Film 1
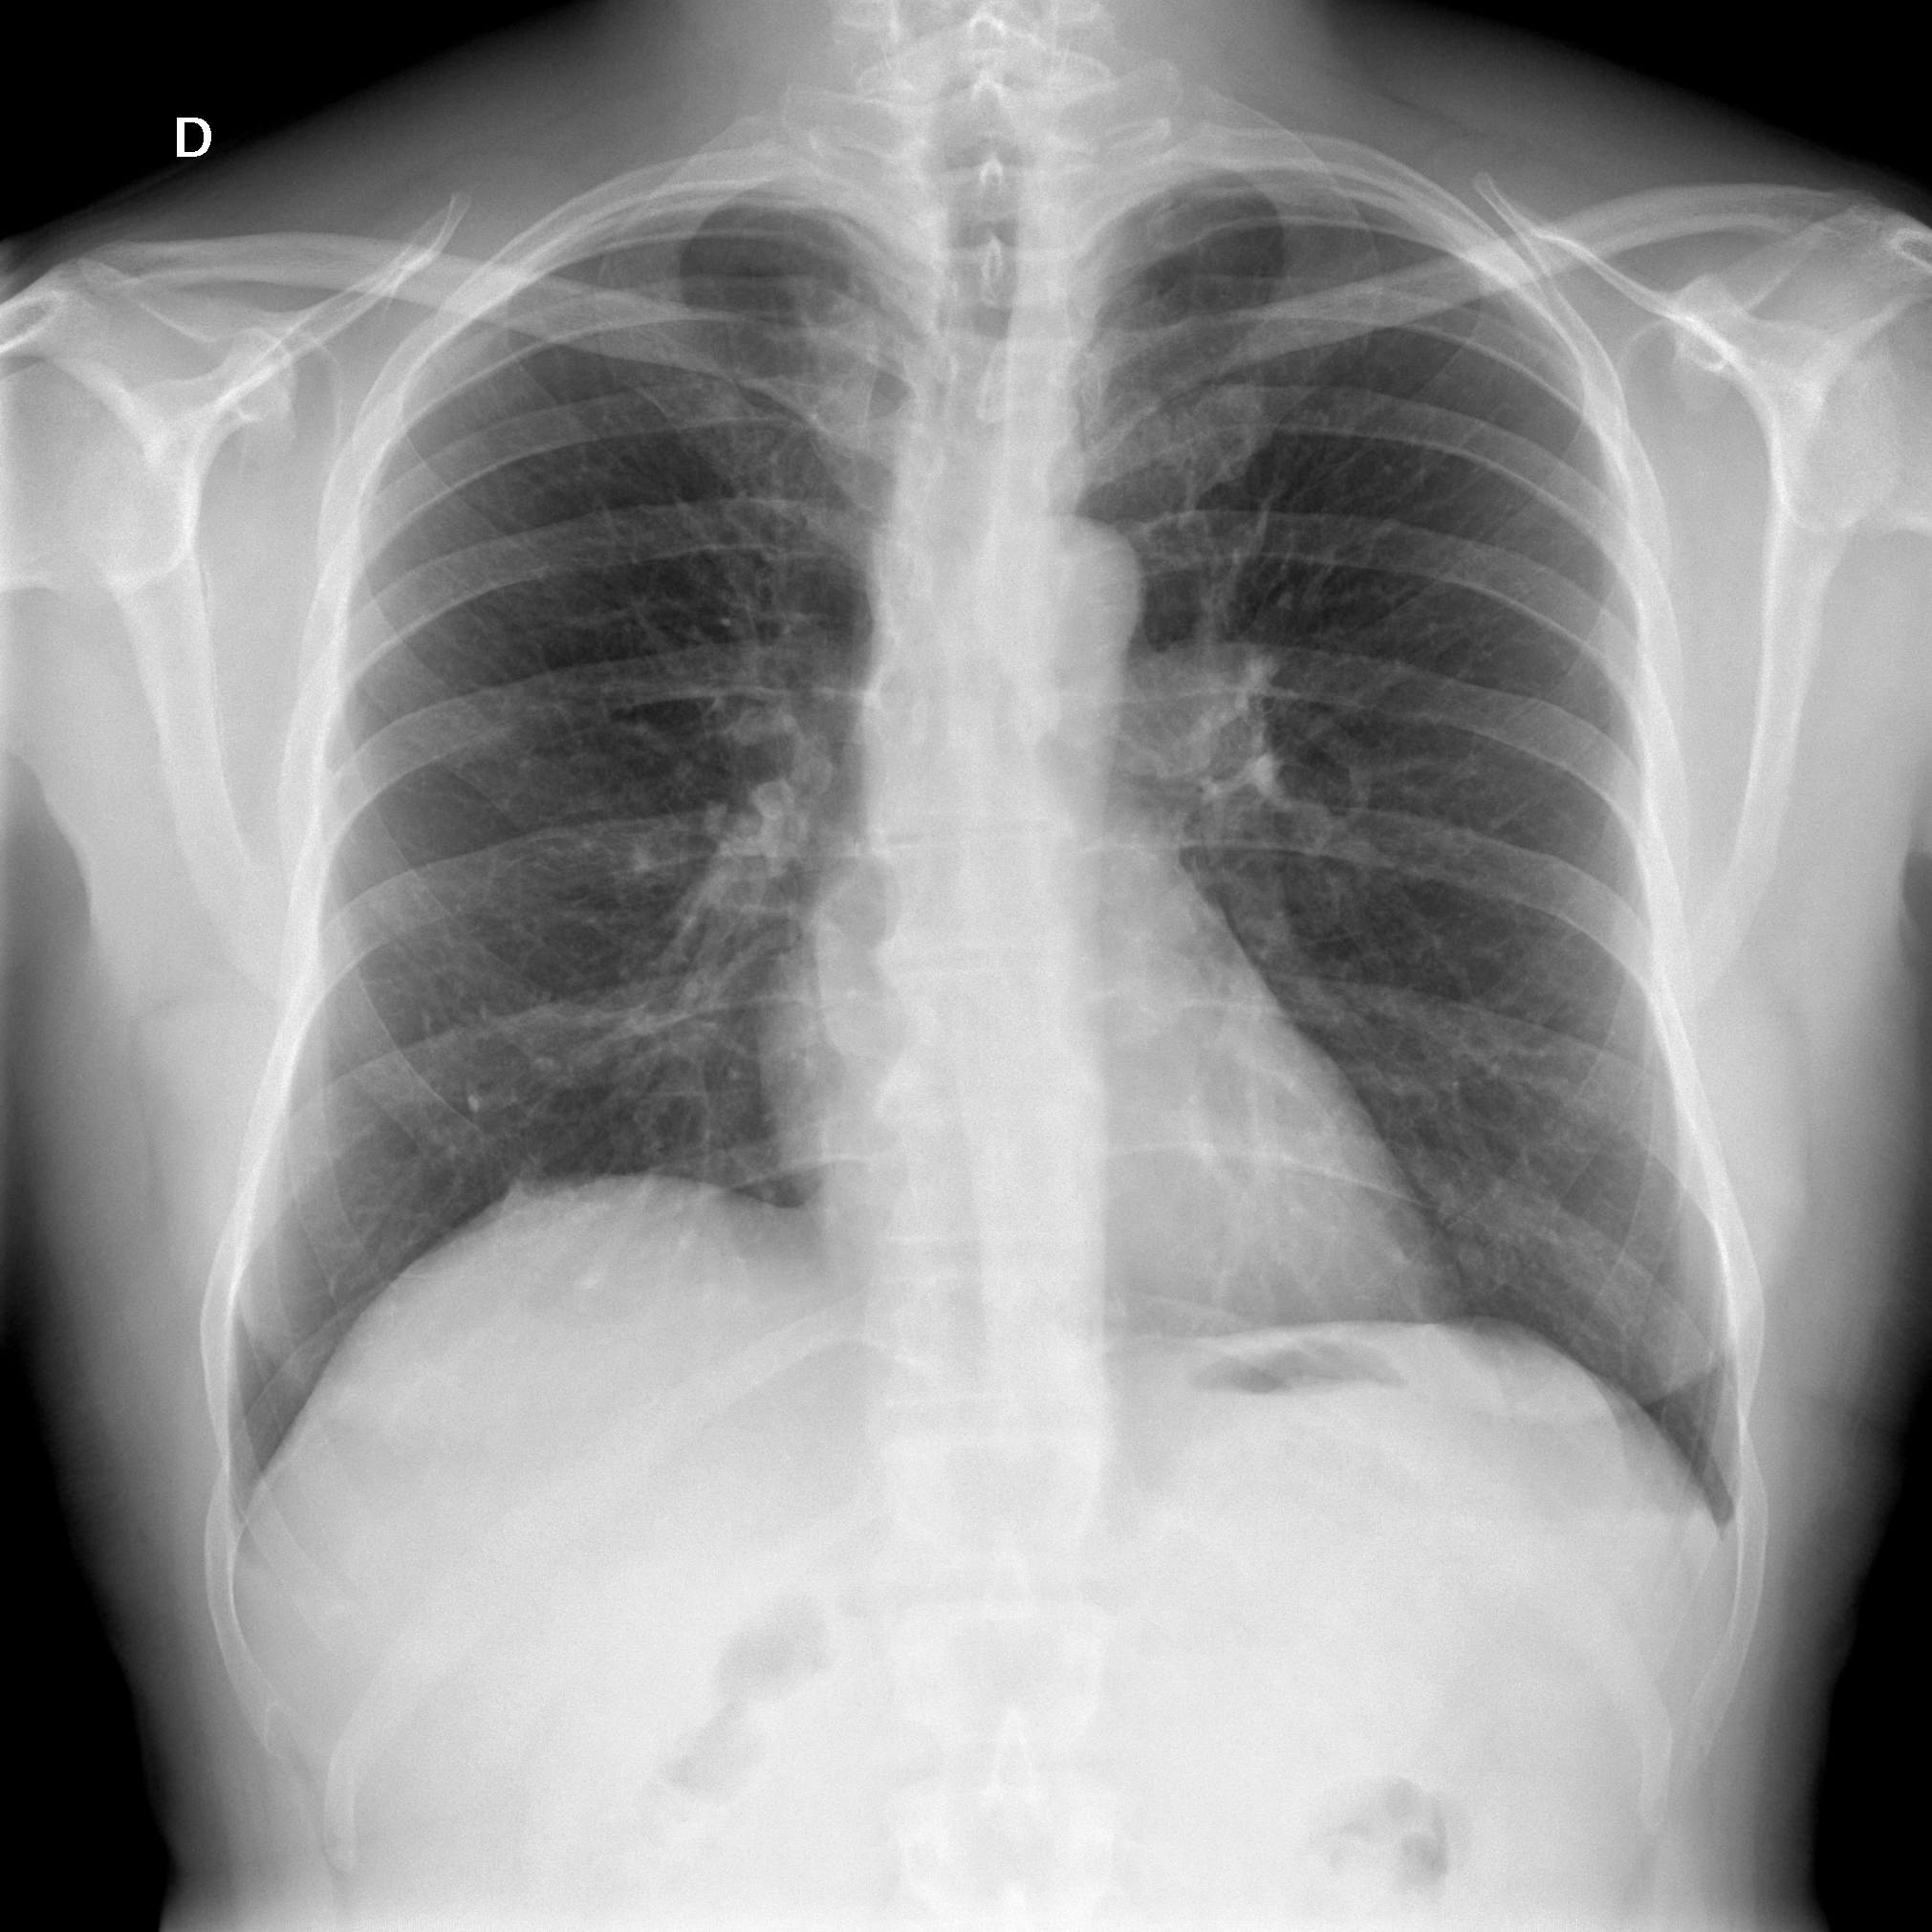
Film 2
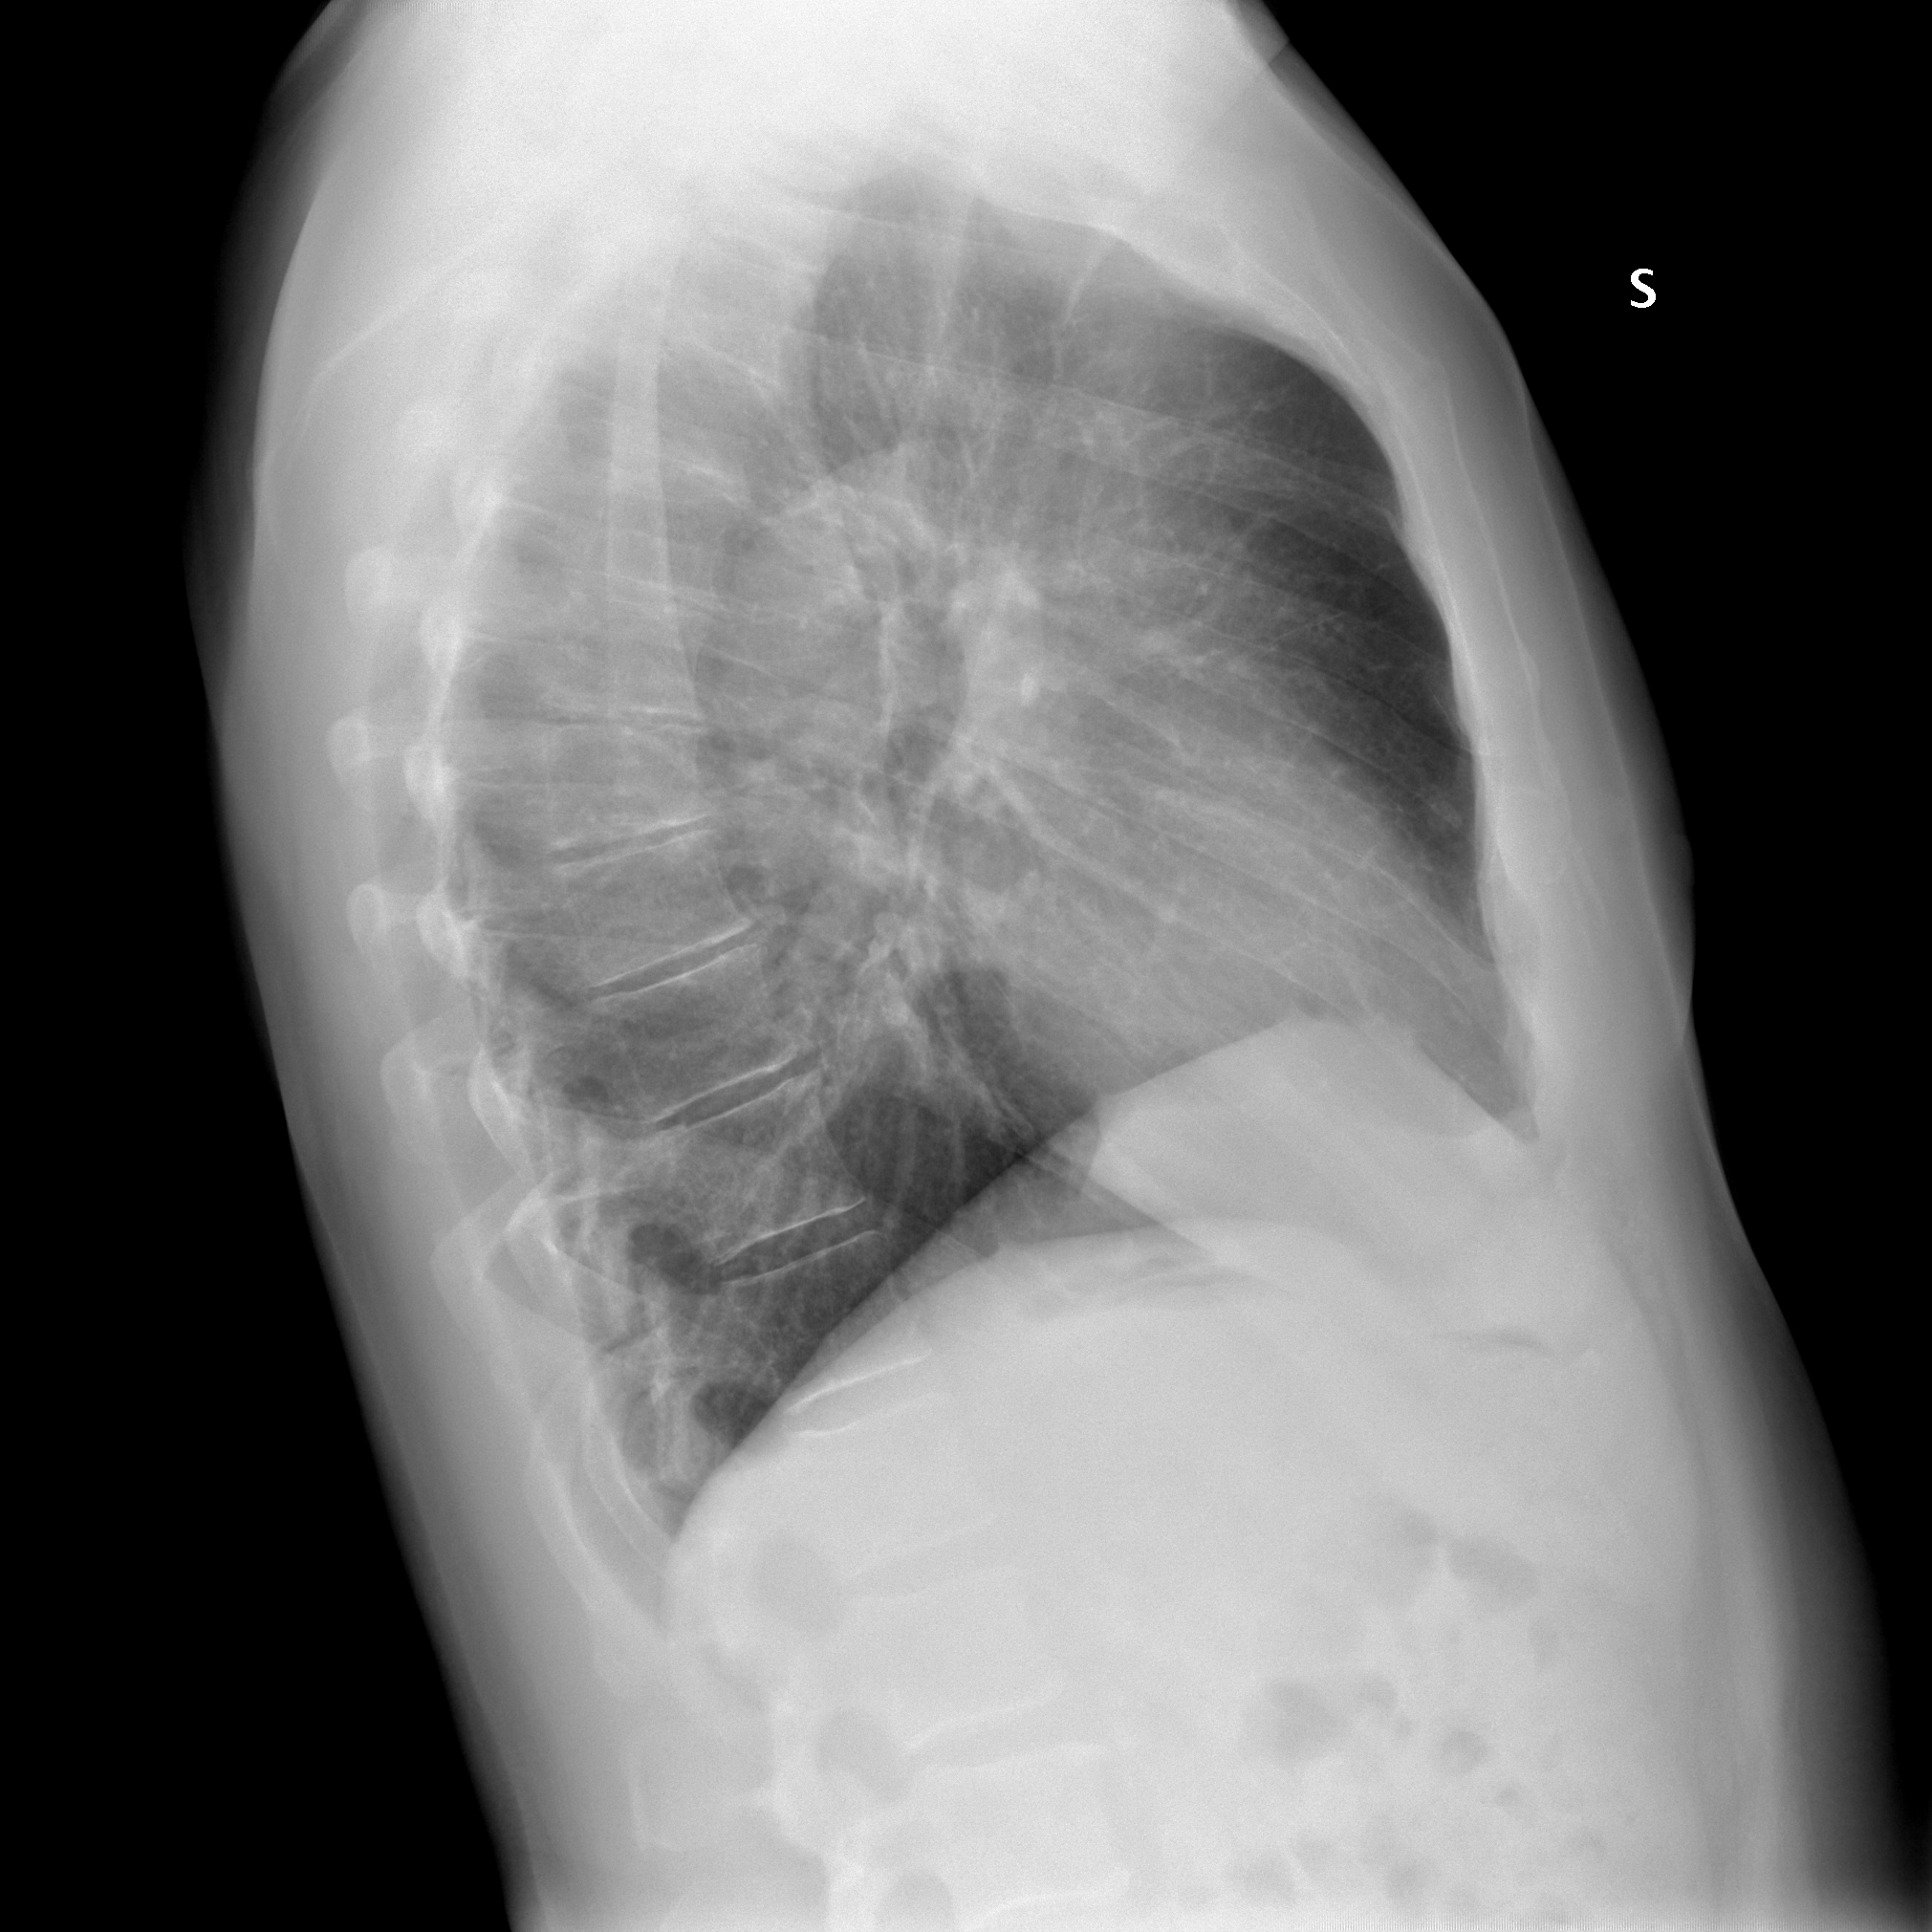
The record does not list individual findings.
Examination: CXR
Projection: PA (Film 1), lateral (Film 2)
COVID-19 swab: negative
Recorded assessment: abnormal (finding recorded)